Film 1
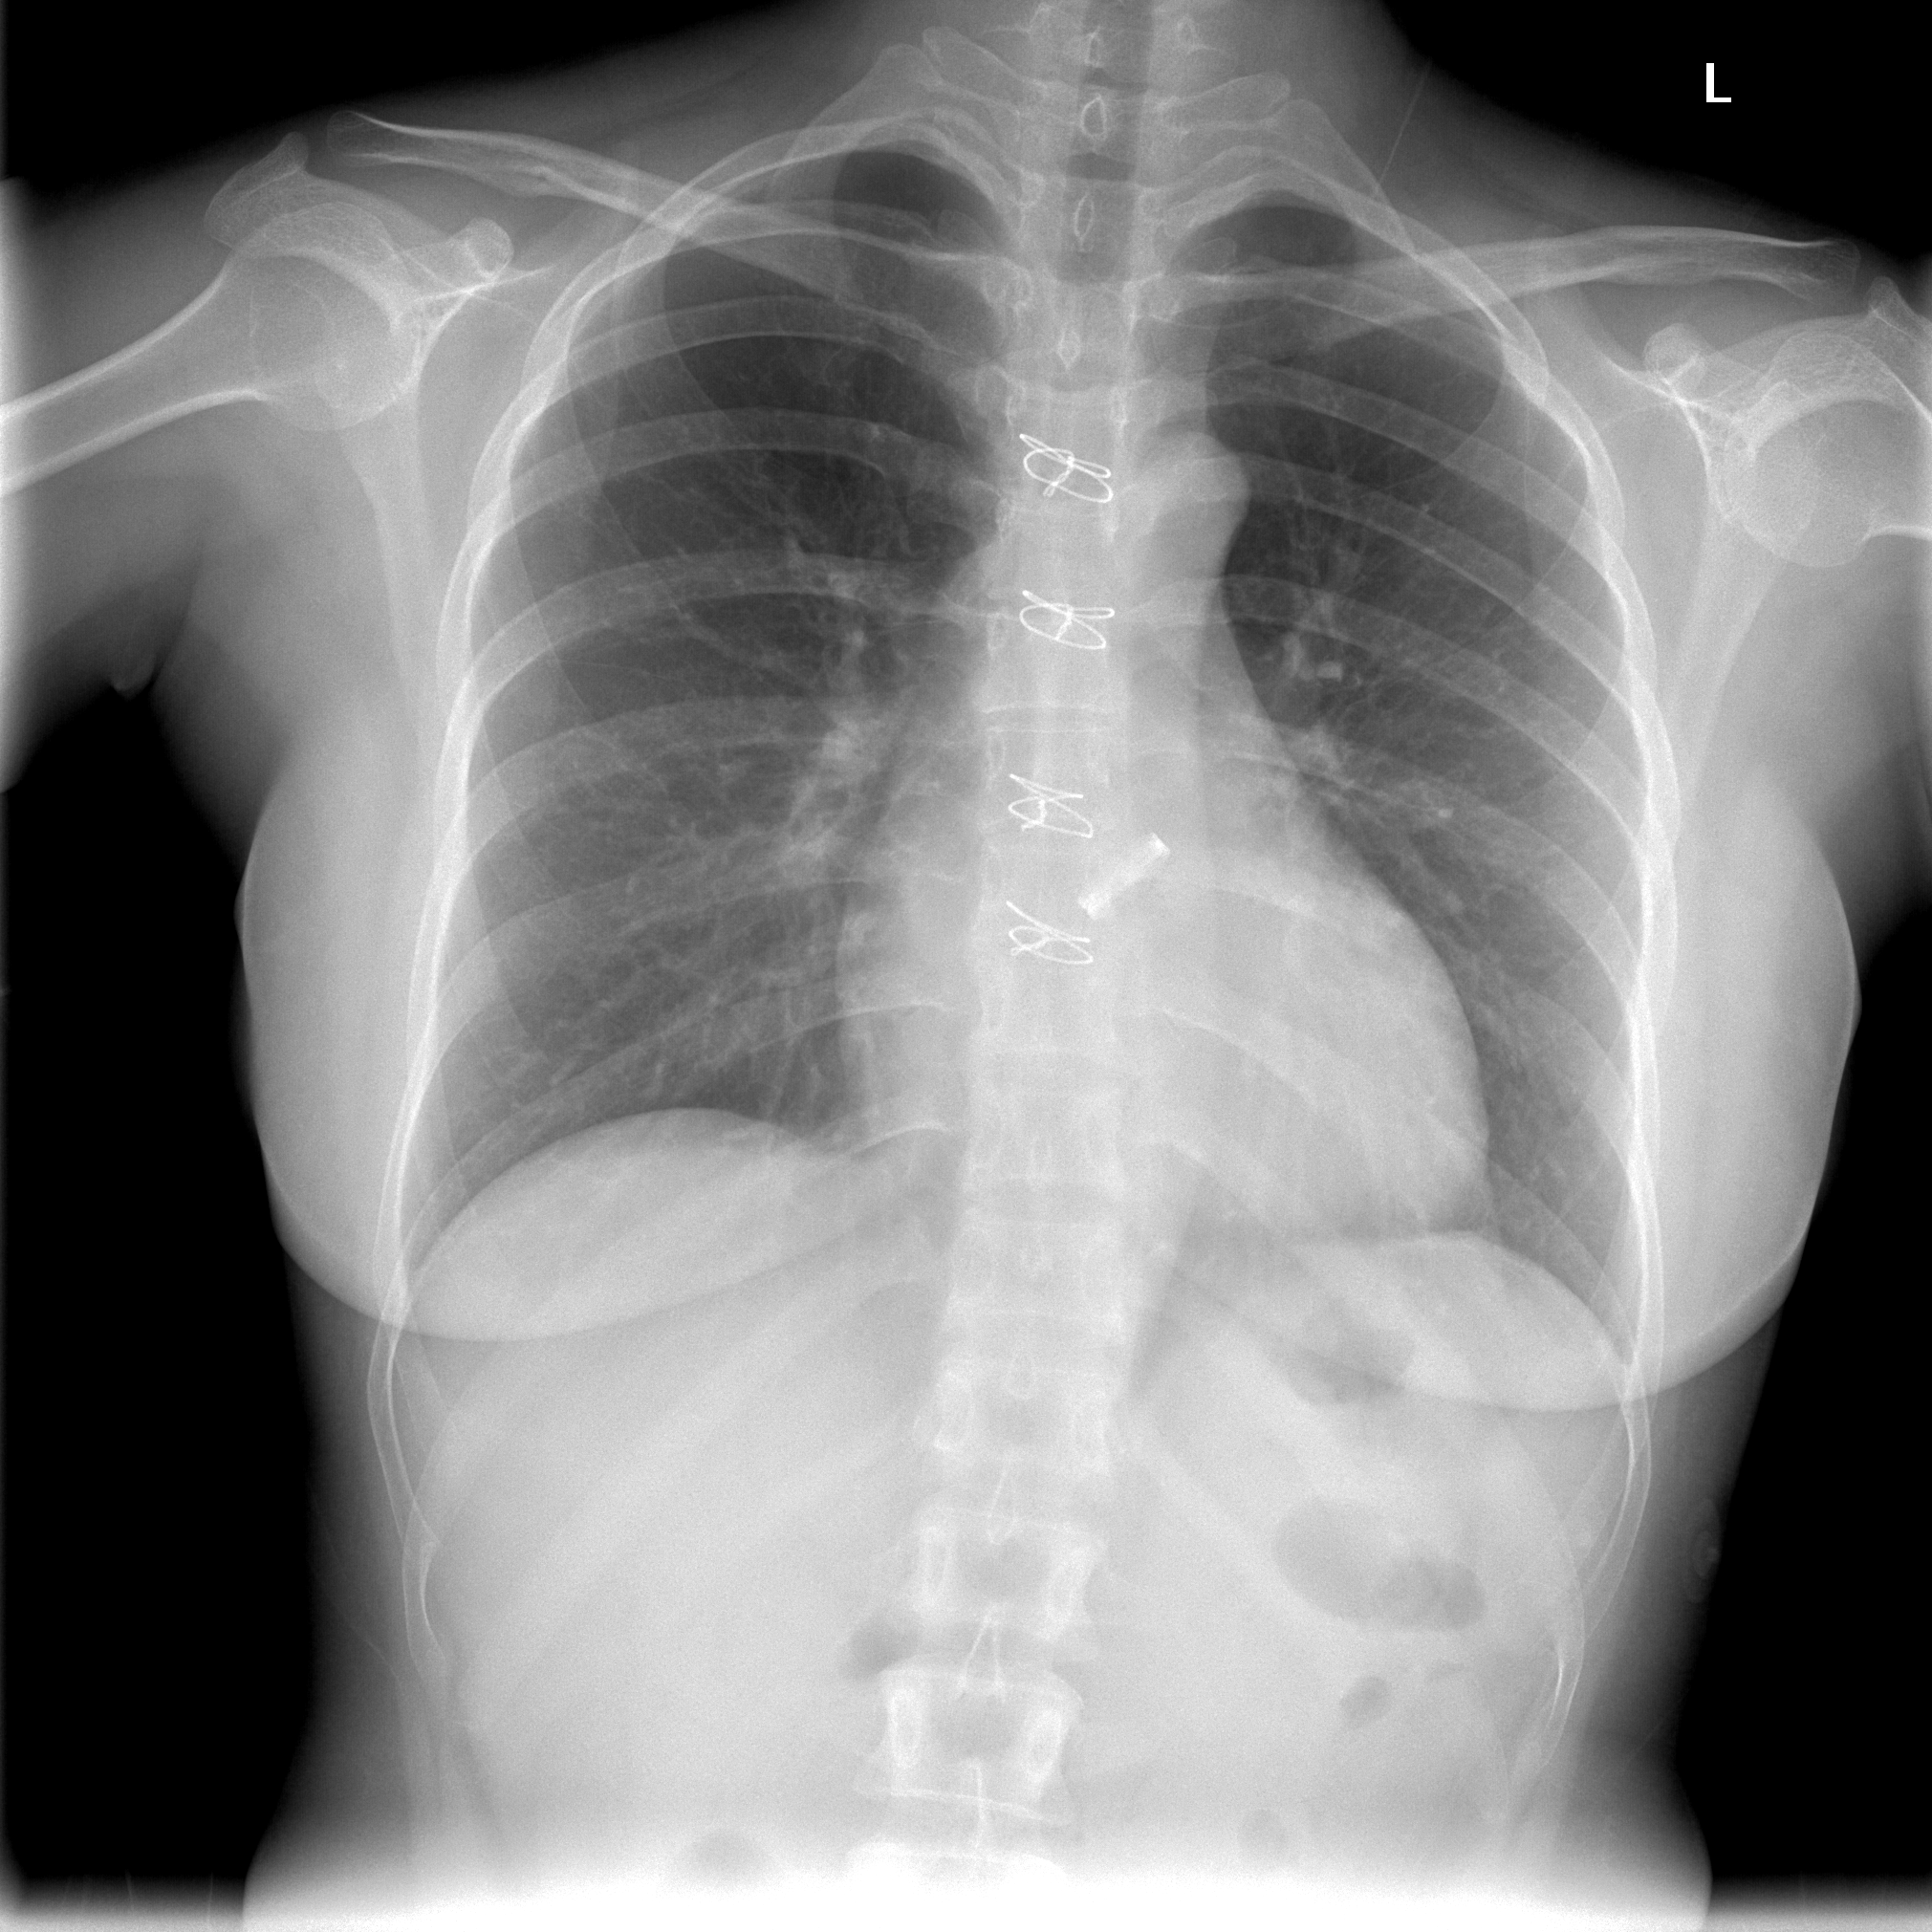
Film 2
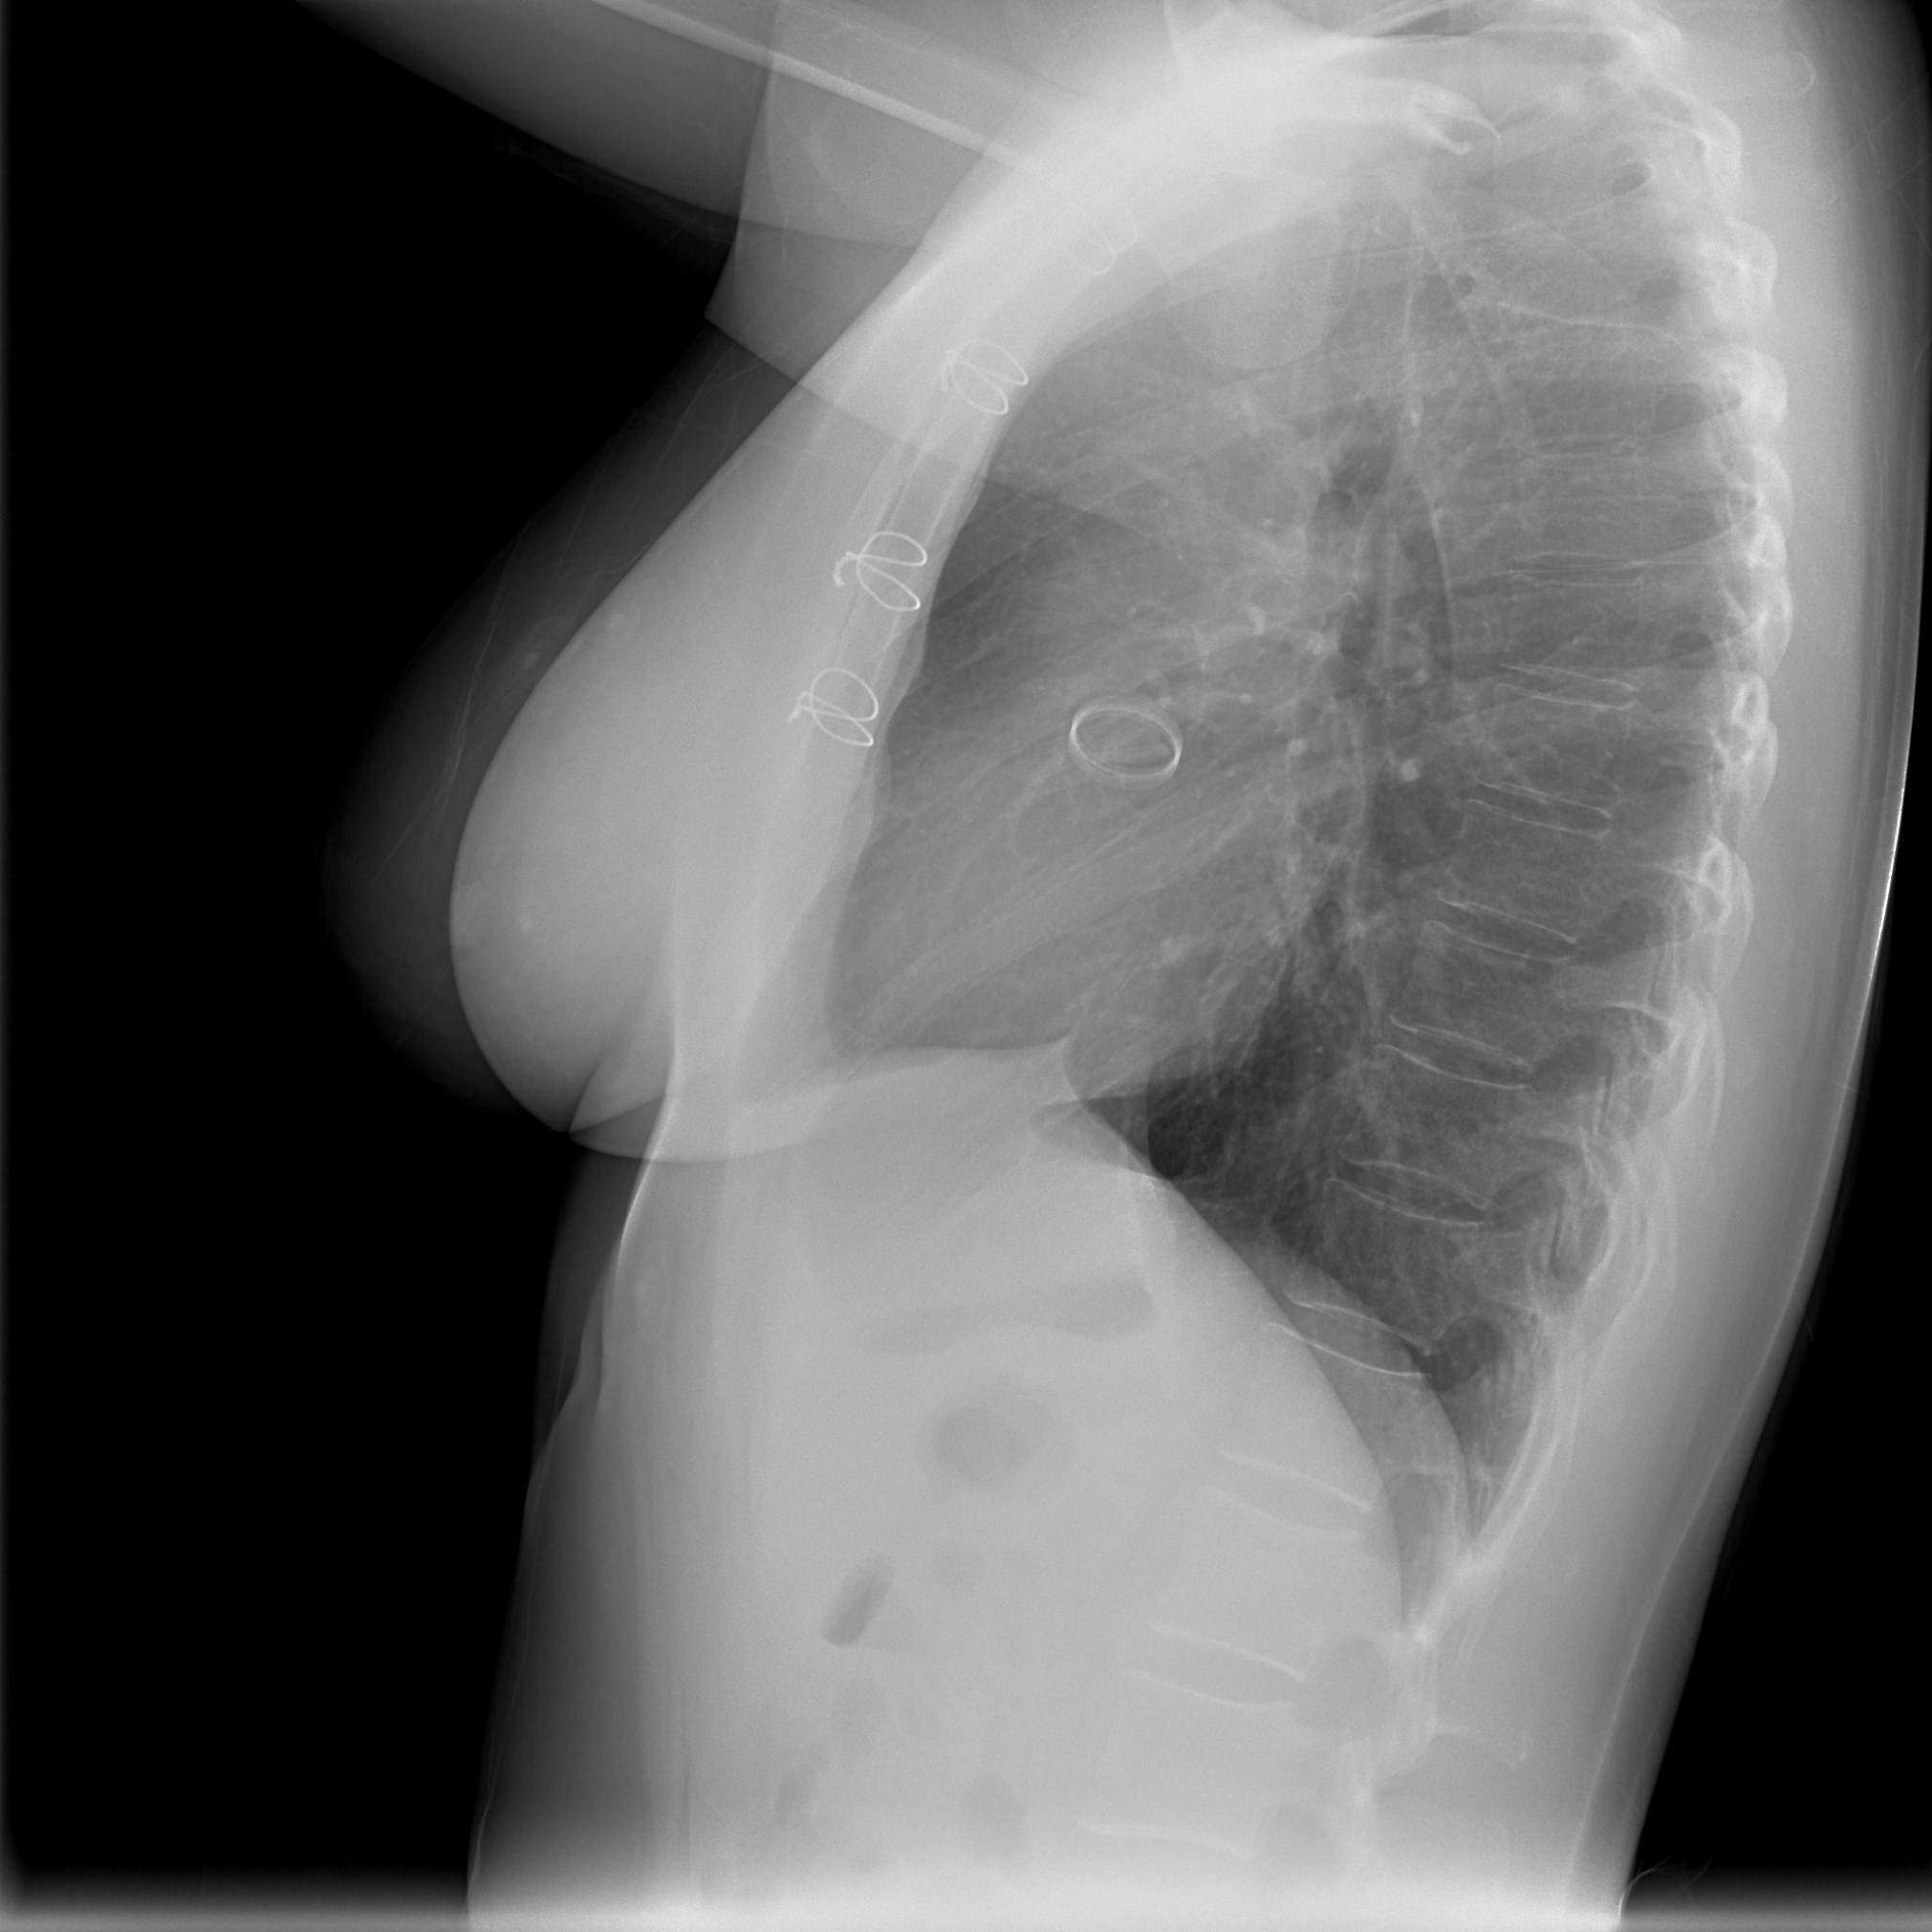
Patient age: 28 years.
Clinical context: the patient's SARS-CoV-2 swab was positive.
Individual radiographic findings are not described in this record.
Study: chest radiograph
View: PA (Film 1), lateral (Film 2)
Patient sex: female
Finding label: no apparent lung finding recorded